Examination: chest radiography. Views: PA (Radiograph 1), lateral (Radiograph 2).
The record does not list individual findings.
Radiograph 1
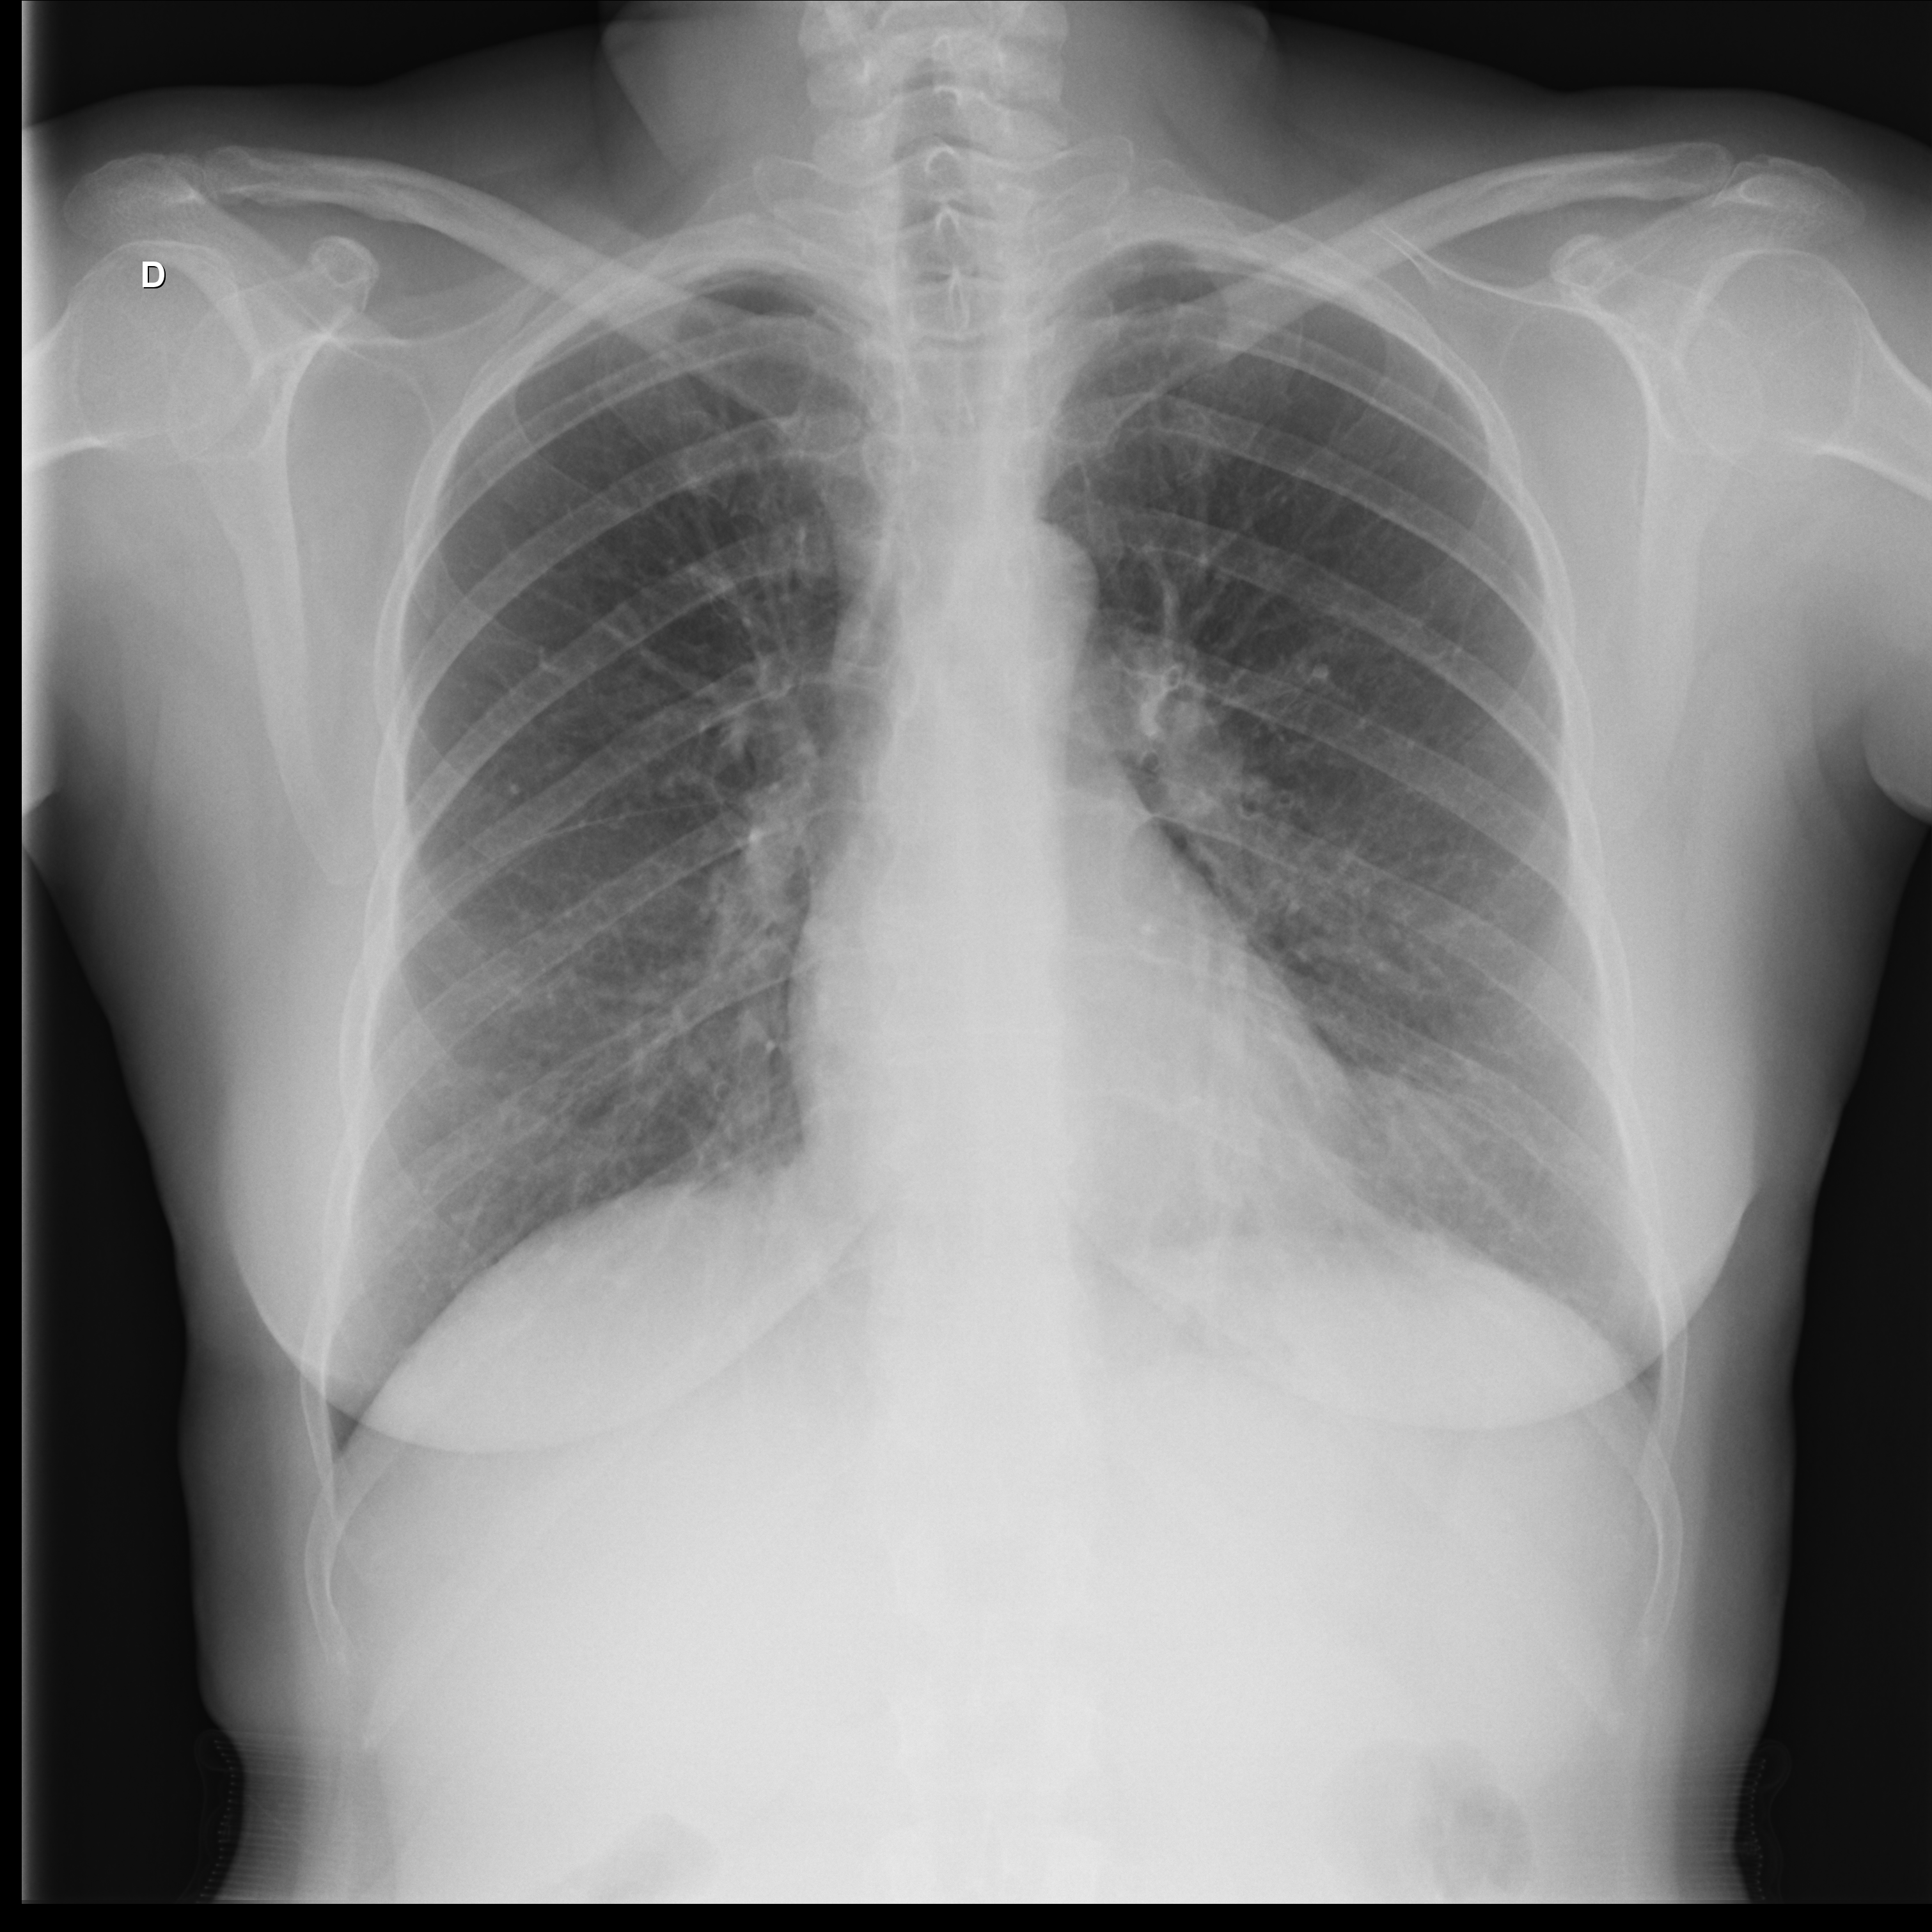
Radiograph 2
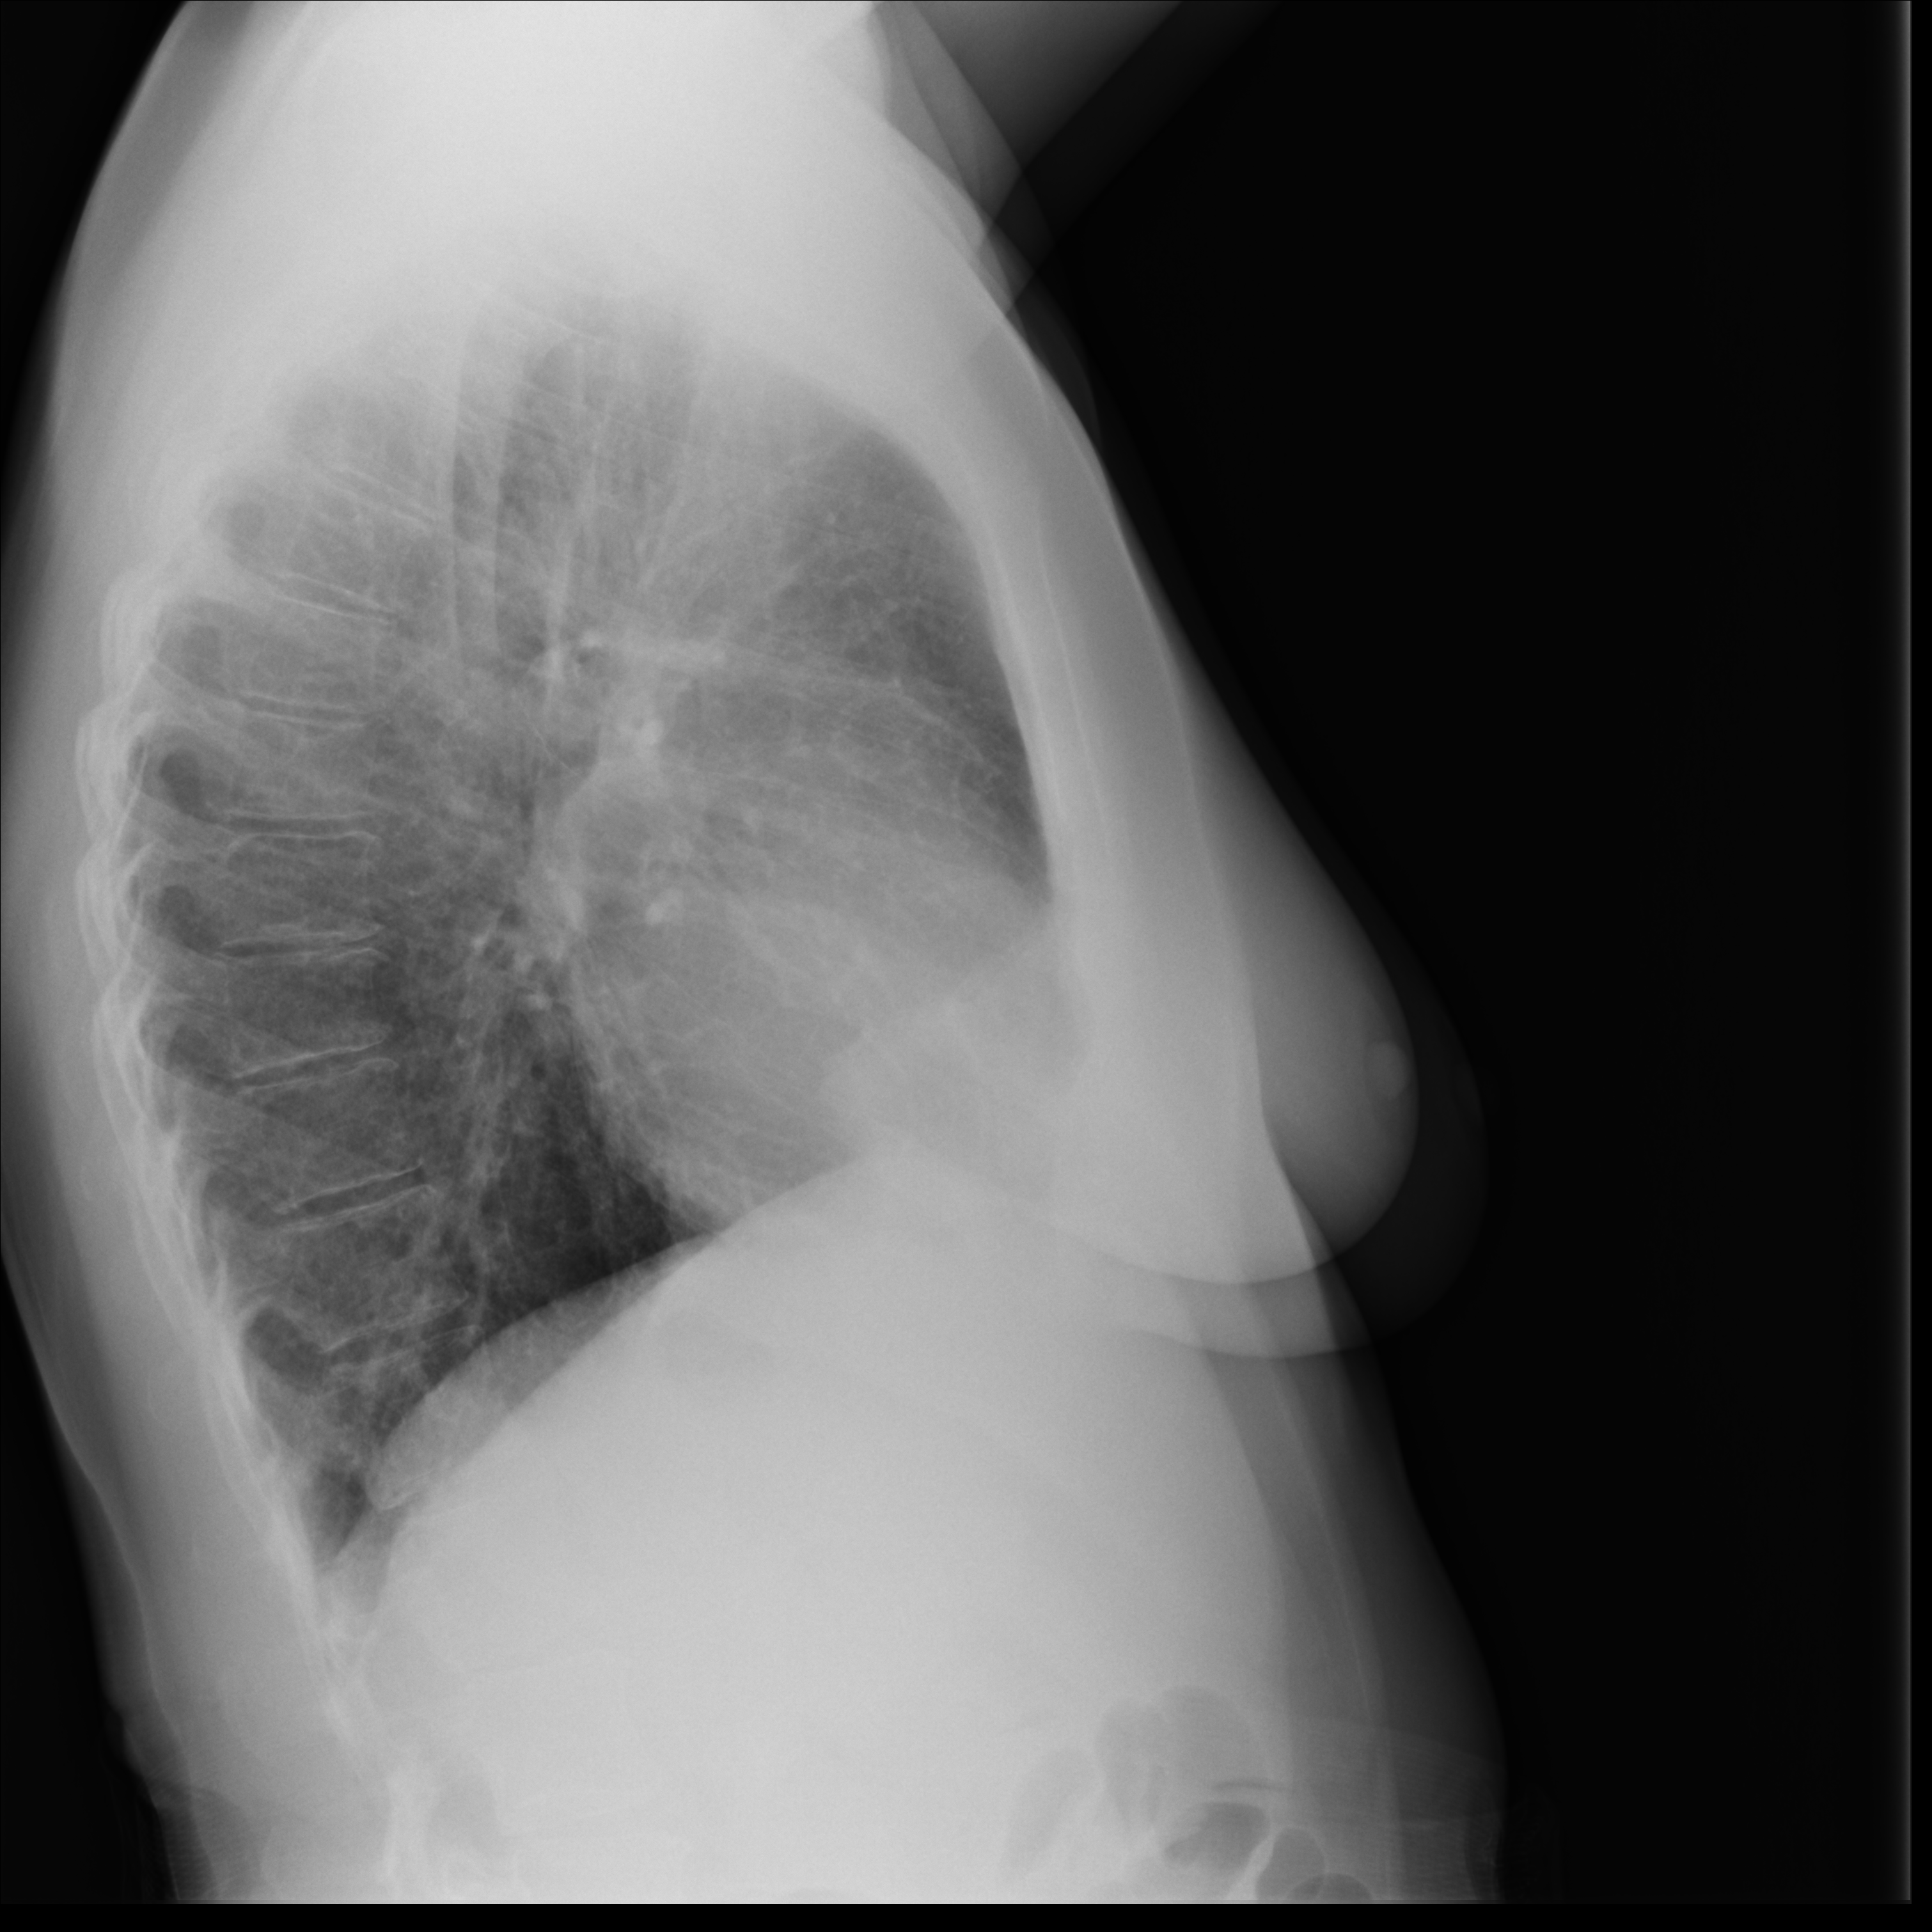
Laboratory testing of a nasopharyngeal swab was negative for SARS-CoV-2.
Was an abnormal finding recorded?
No. The examination was labelled as showing no apparent lung abnormality.